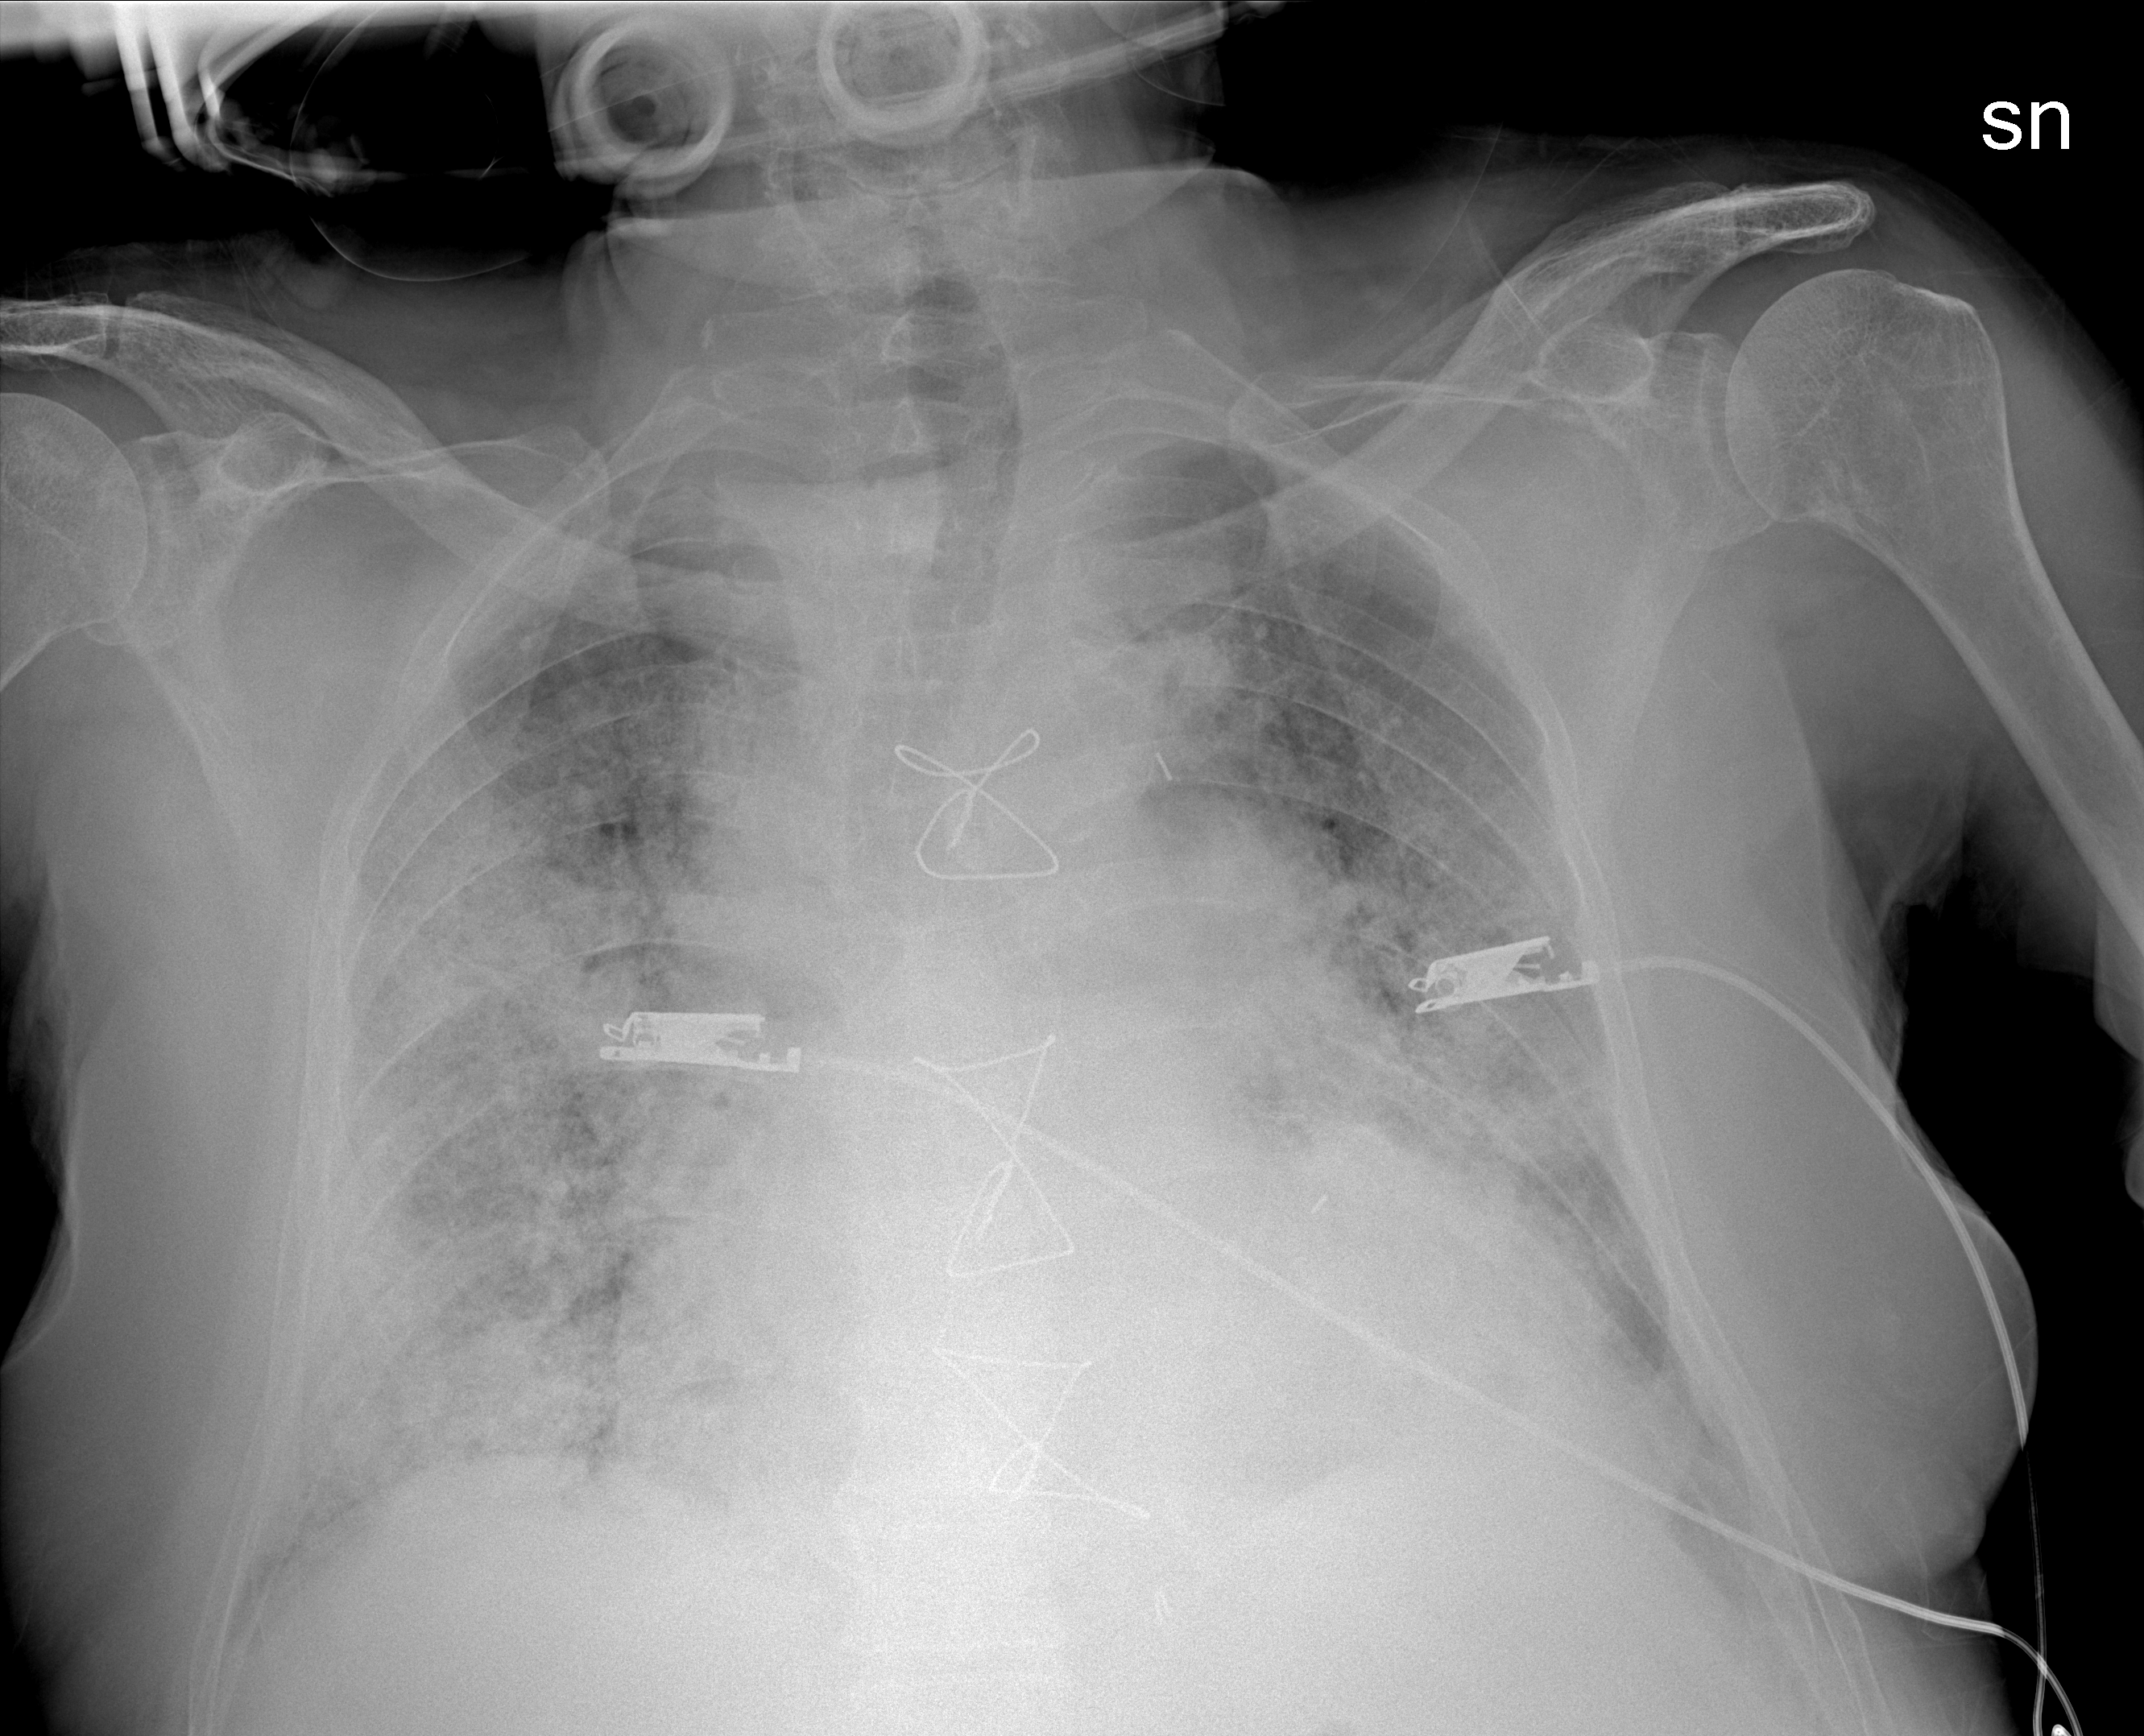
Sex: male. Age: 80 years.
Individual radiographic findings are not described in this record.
Plain film of the chest, anteroposterior (AP) view.
Radiologists classed the examination as showing a radiological finding.
A nasopharyngeal swab confirmed SARS-CoV-2 infection in this patient.